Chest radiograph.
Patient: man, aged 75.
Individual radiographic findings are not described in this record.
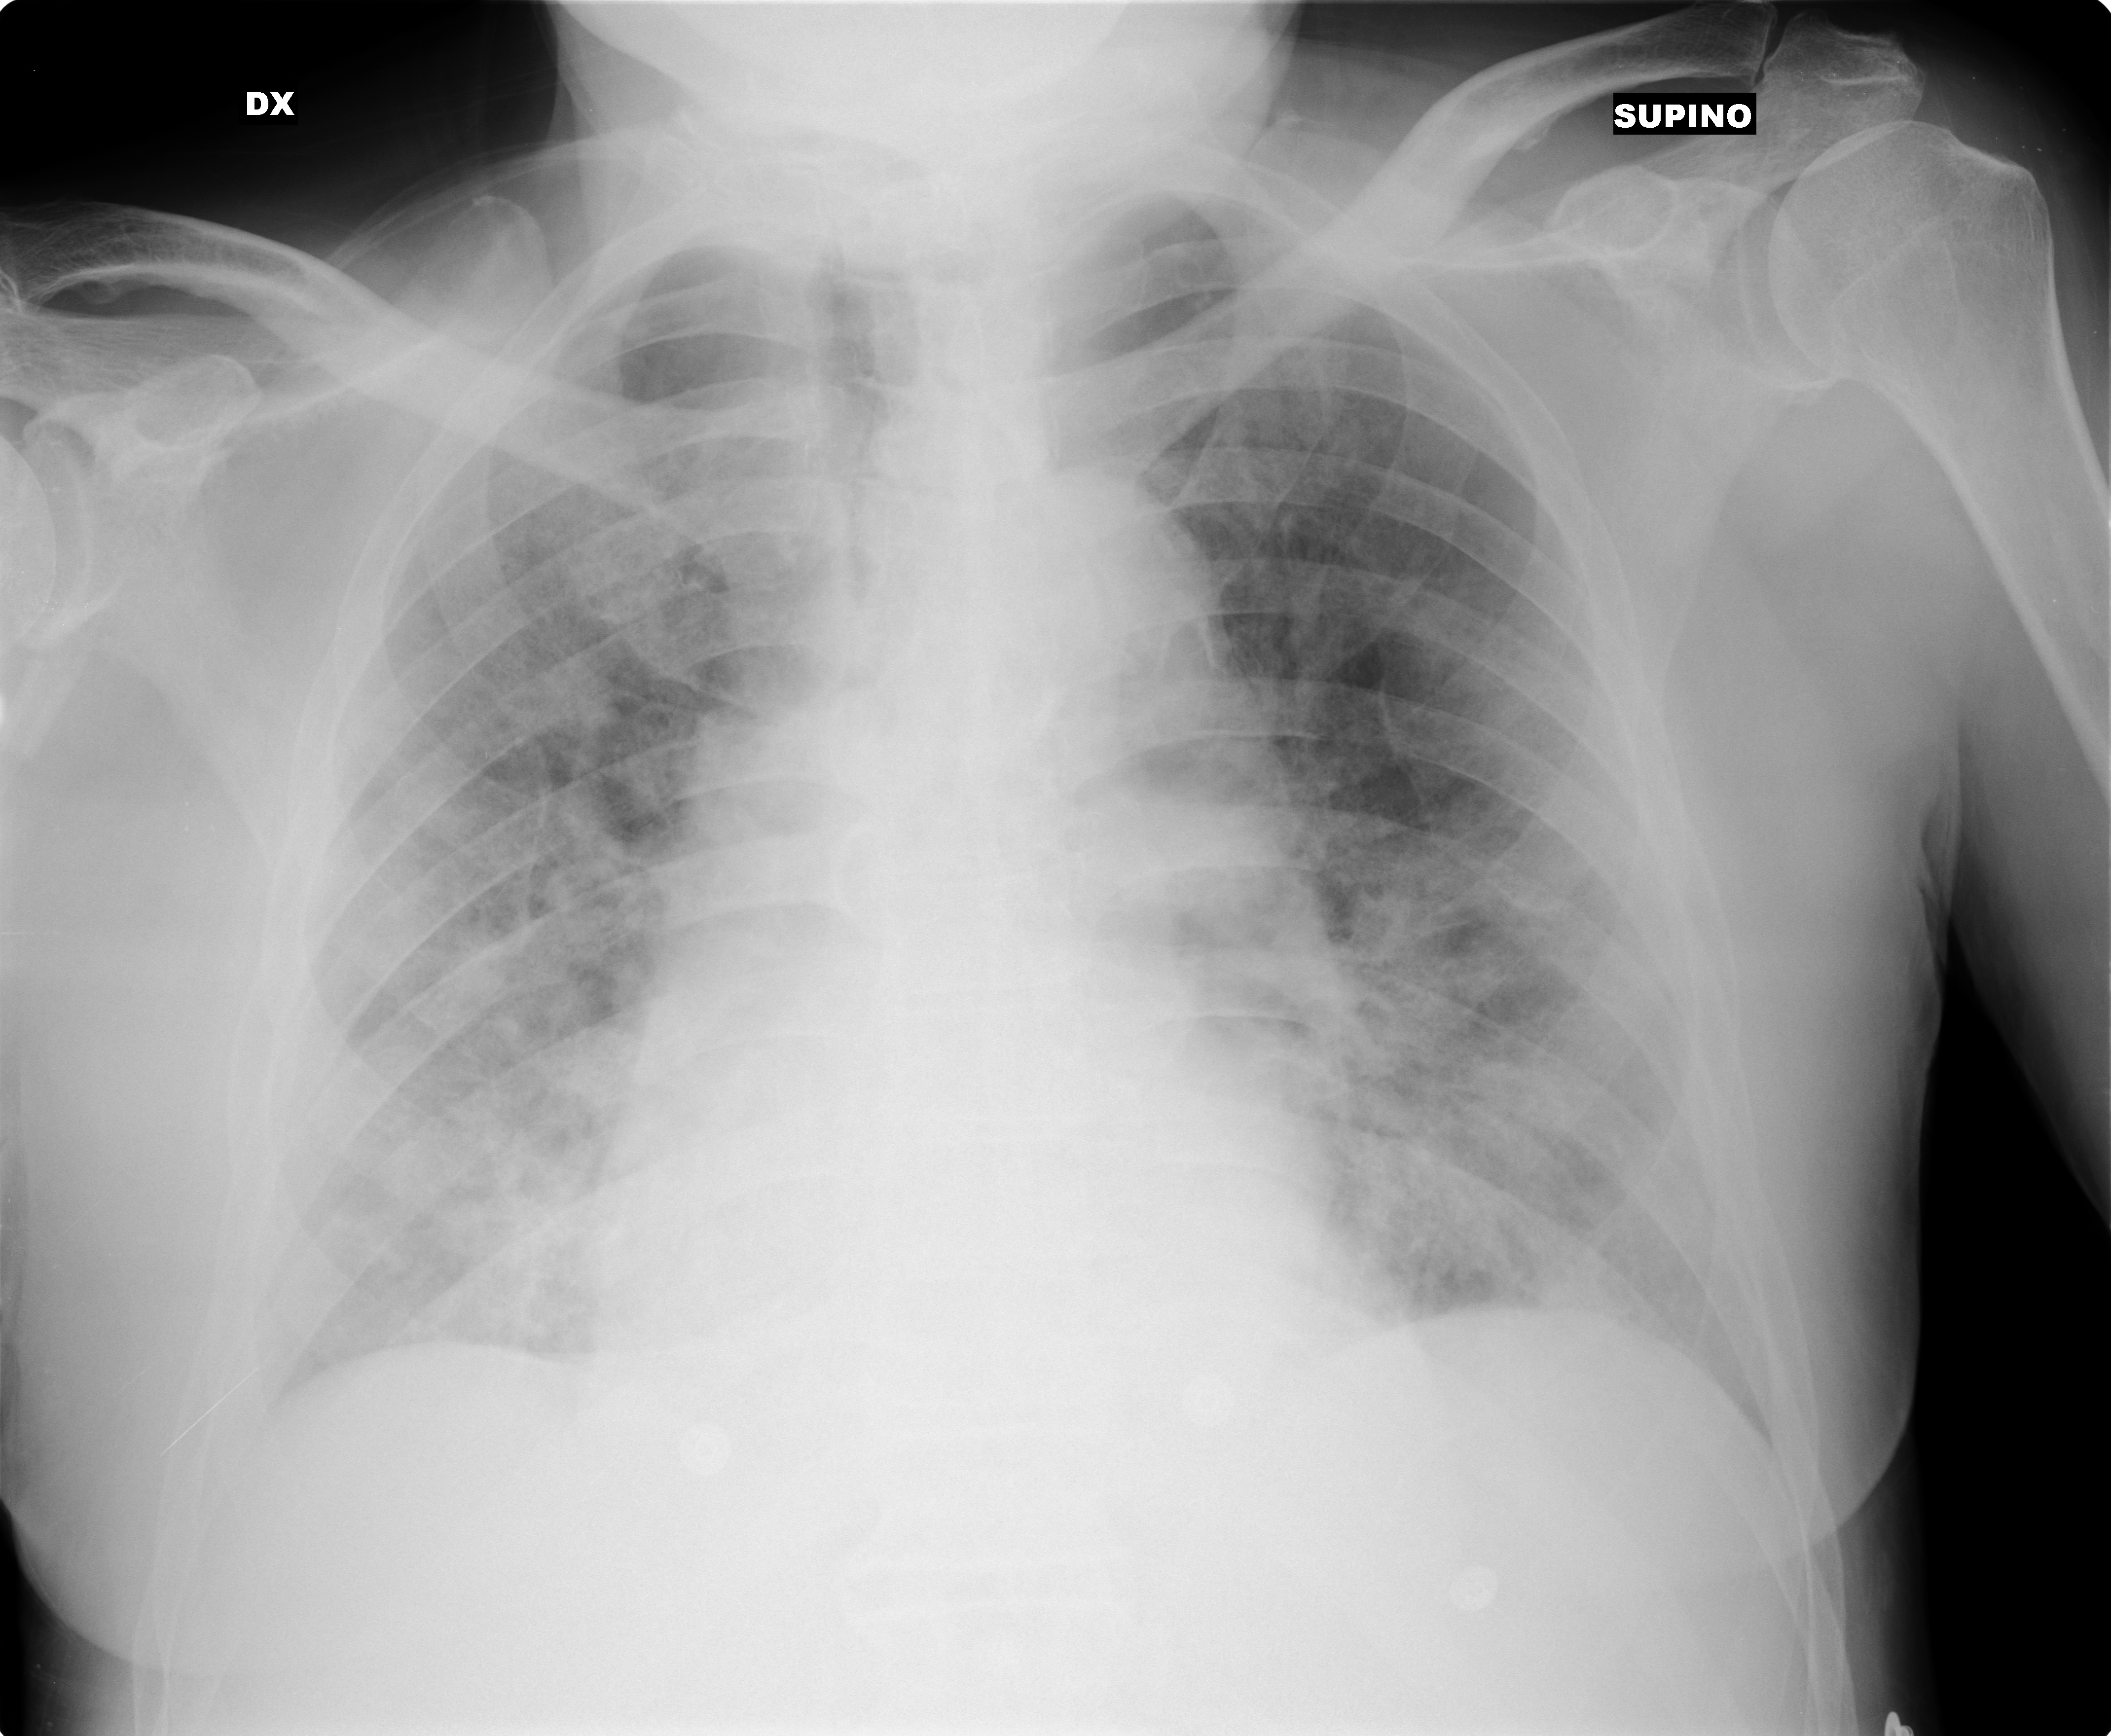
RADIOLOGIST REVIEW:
Radiological finding recorded.
LABORATORY (SARS-CoV-2, nasopharyngeal swab):
Positive (virus detected).